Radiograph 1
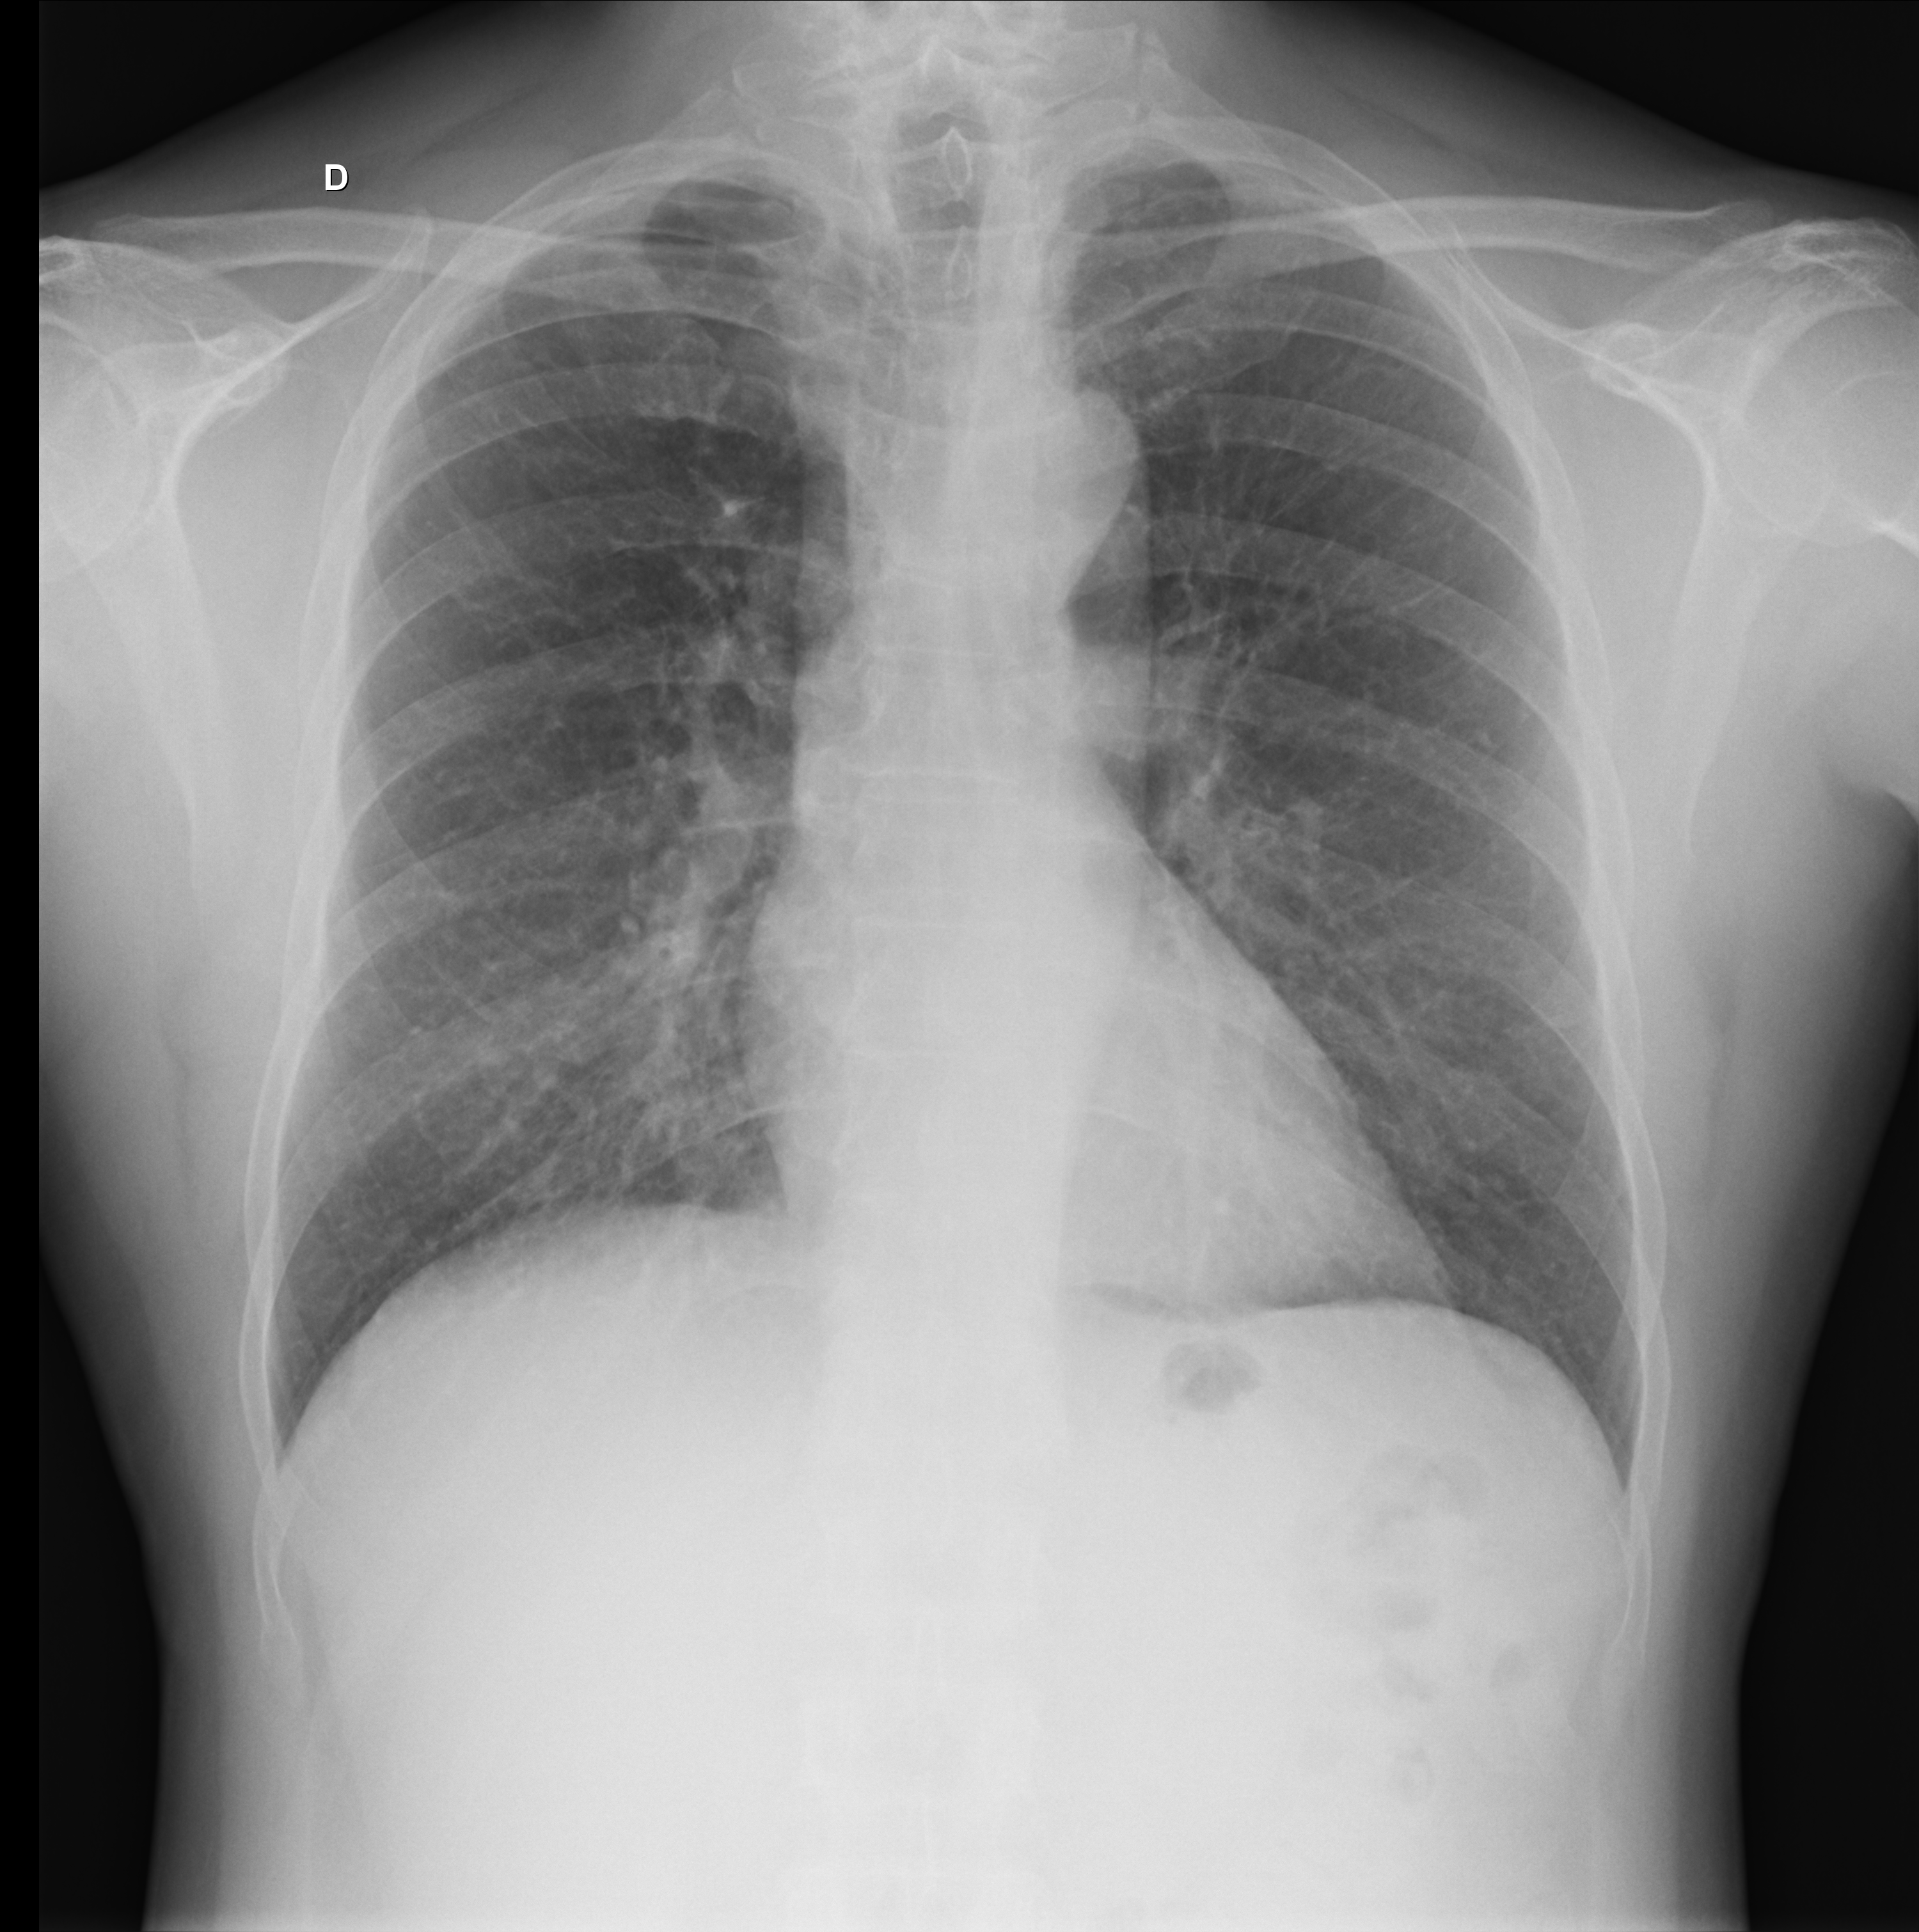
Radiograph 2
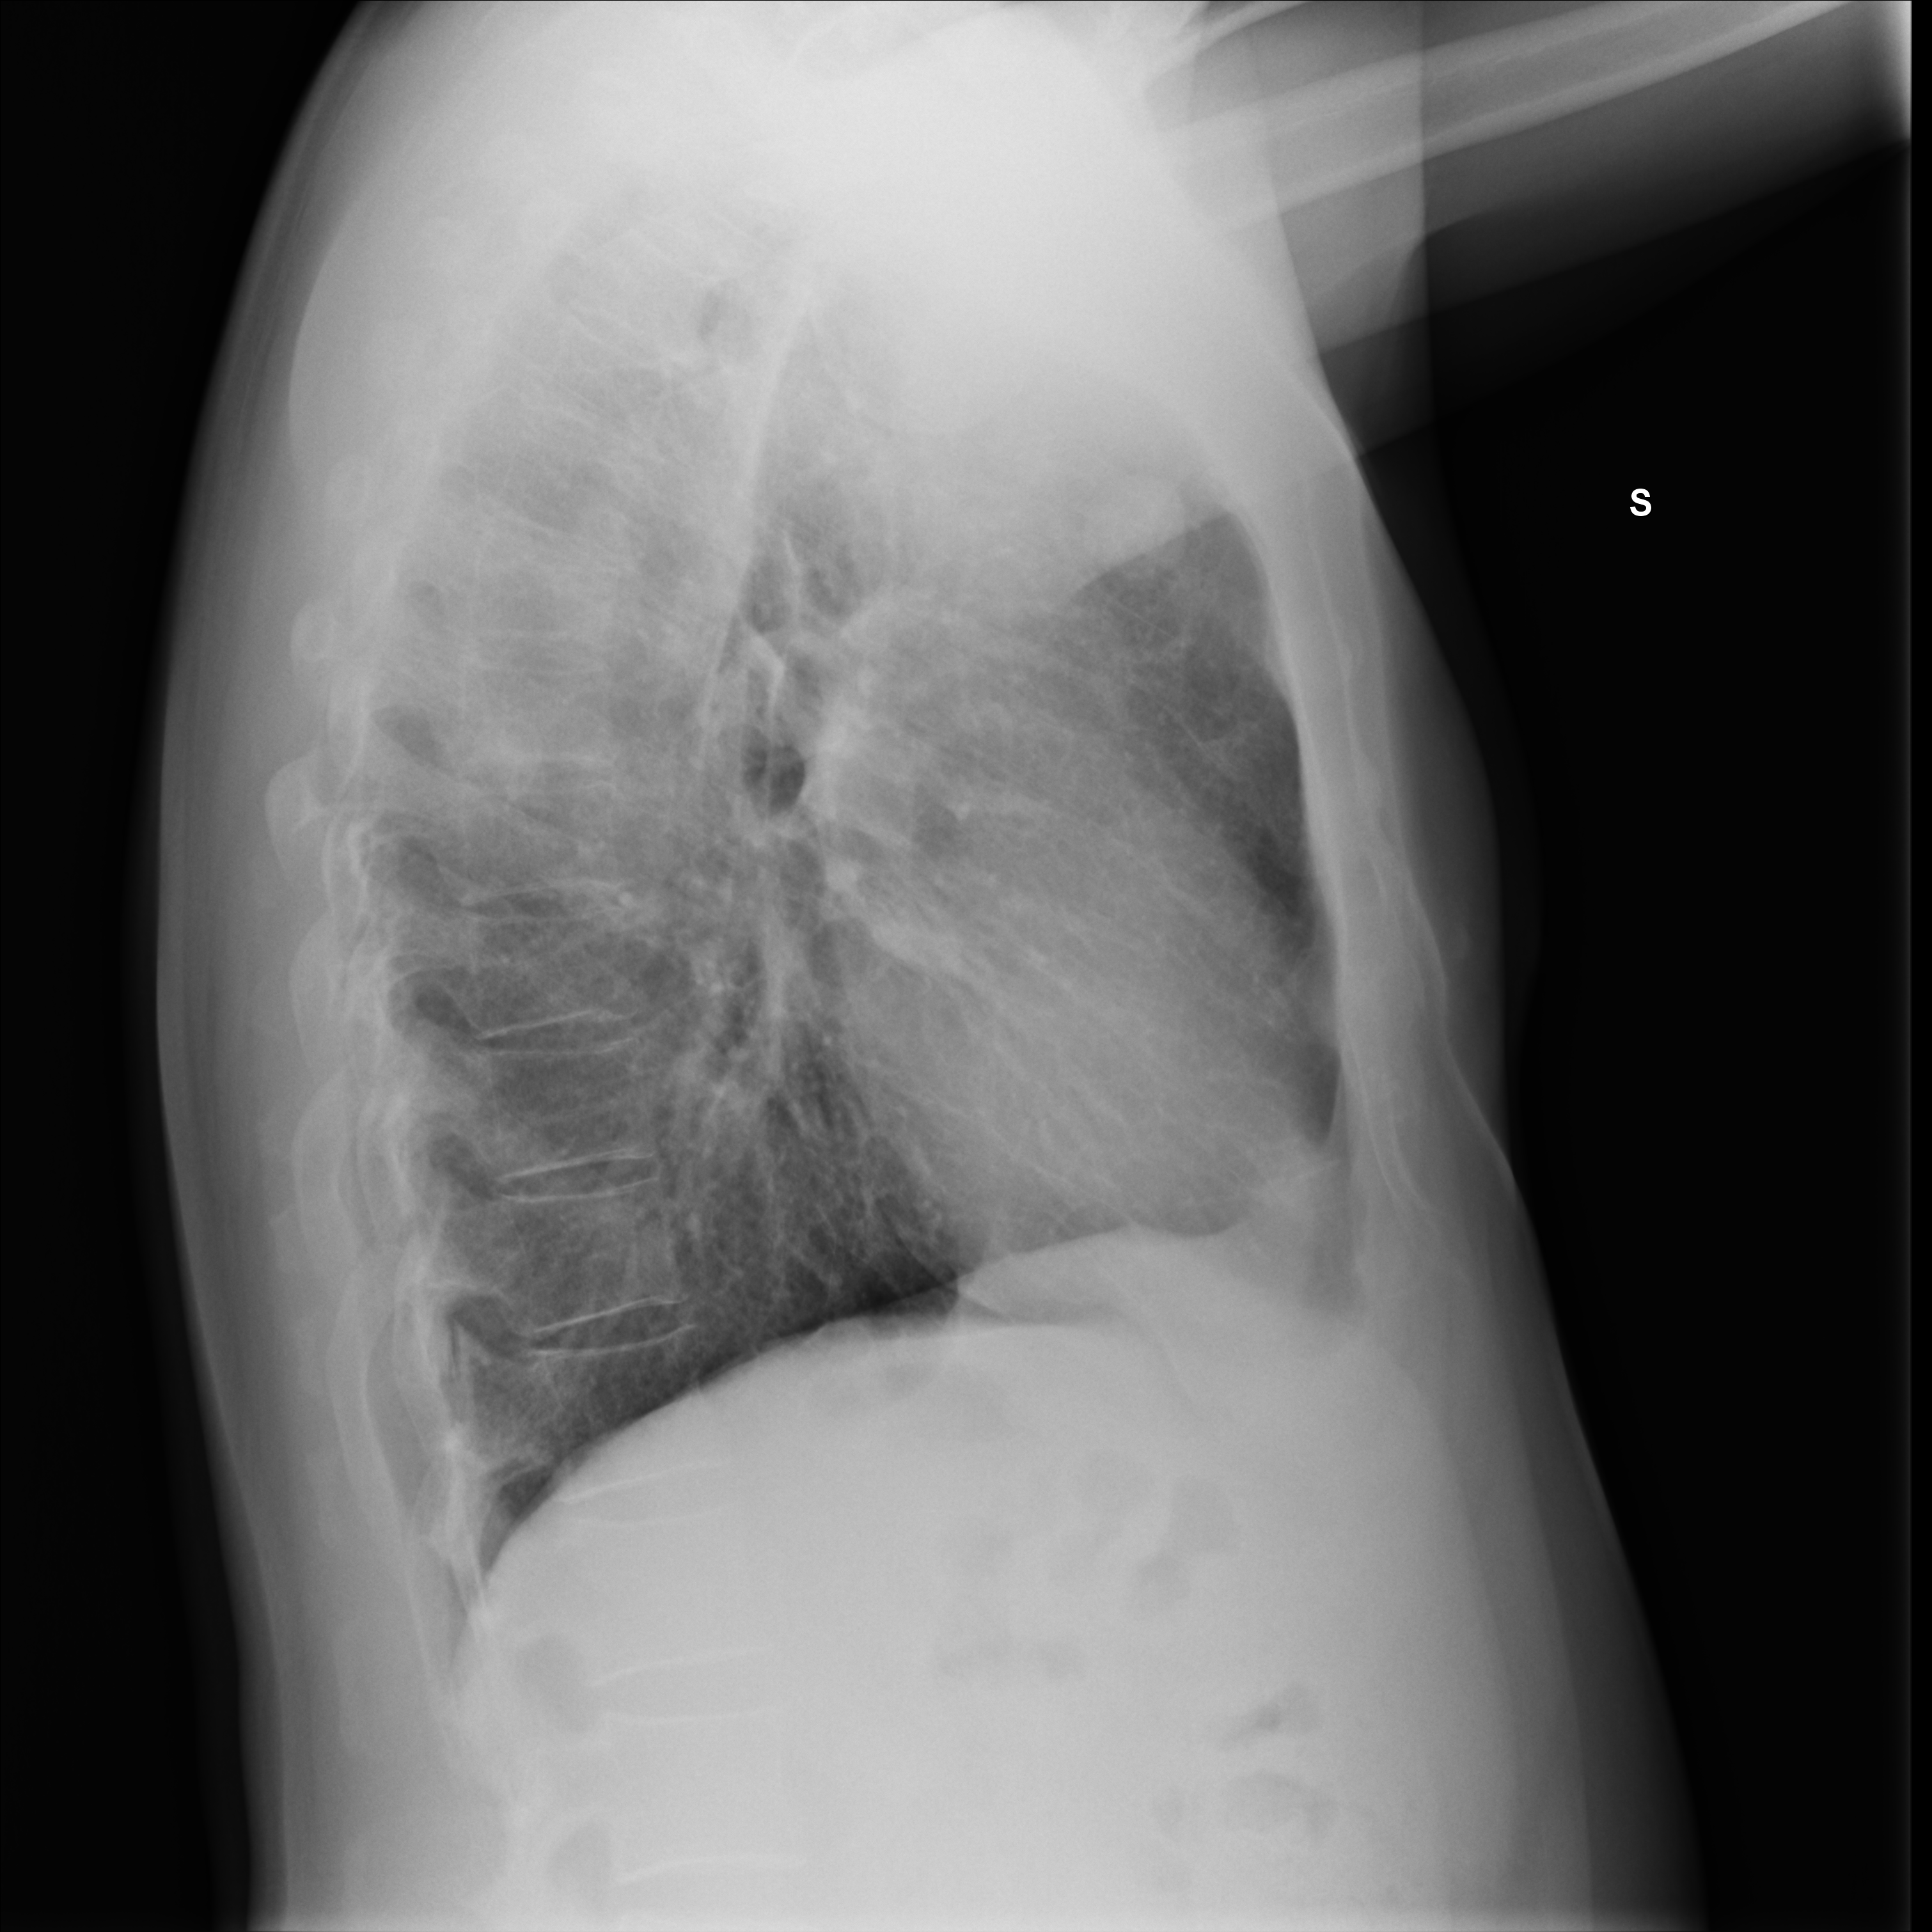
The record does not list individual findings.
Study: CXR
View: PA (Radiograph 1), lateral (Radiograph 2)
SARS-CoV-2 swab result: negative (virus not detected)
Finding label: radiological finding recorded